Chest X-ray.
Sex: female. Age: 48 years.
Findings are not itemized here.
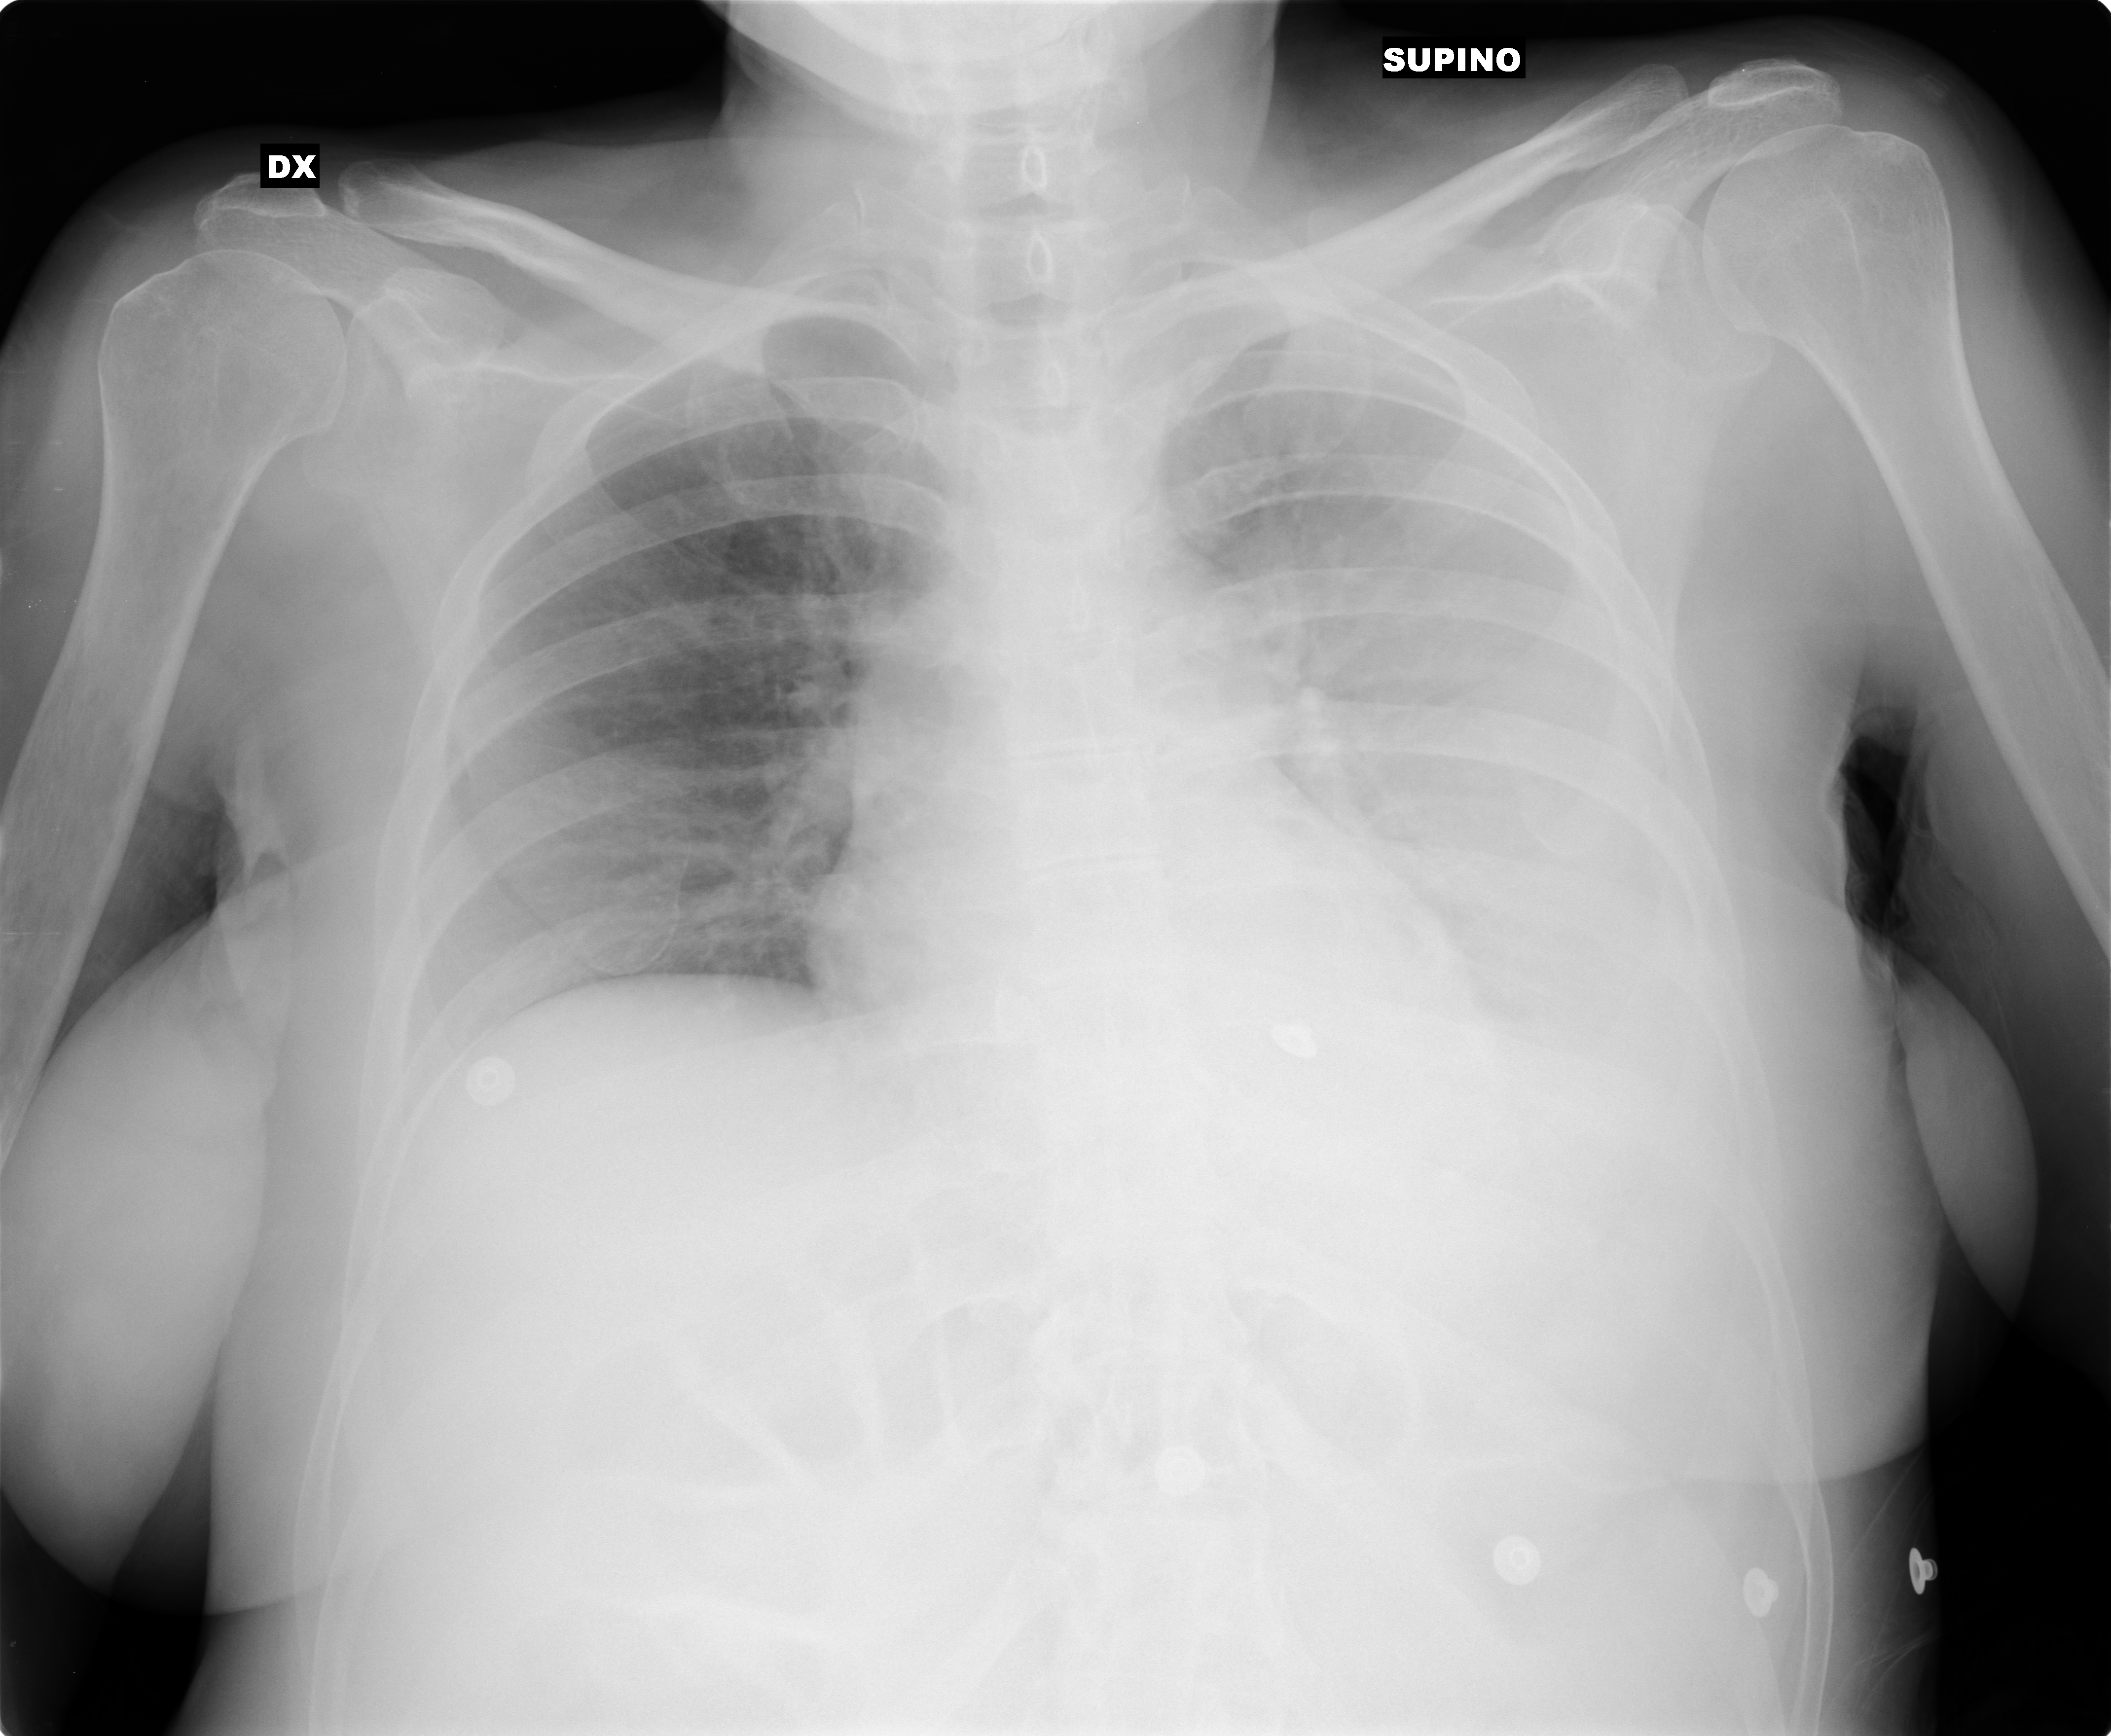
Laboratory testing of a nasopharyngeal swab was positive for SARS-CoV-2.